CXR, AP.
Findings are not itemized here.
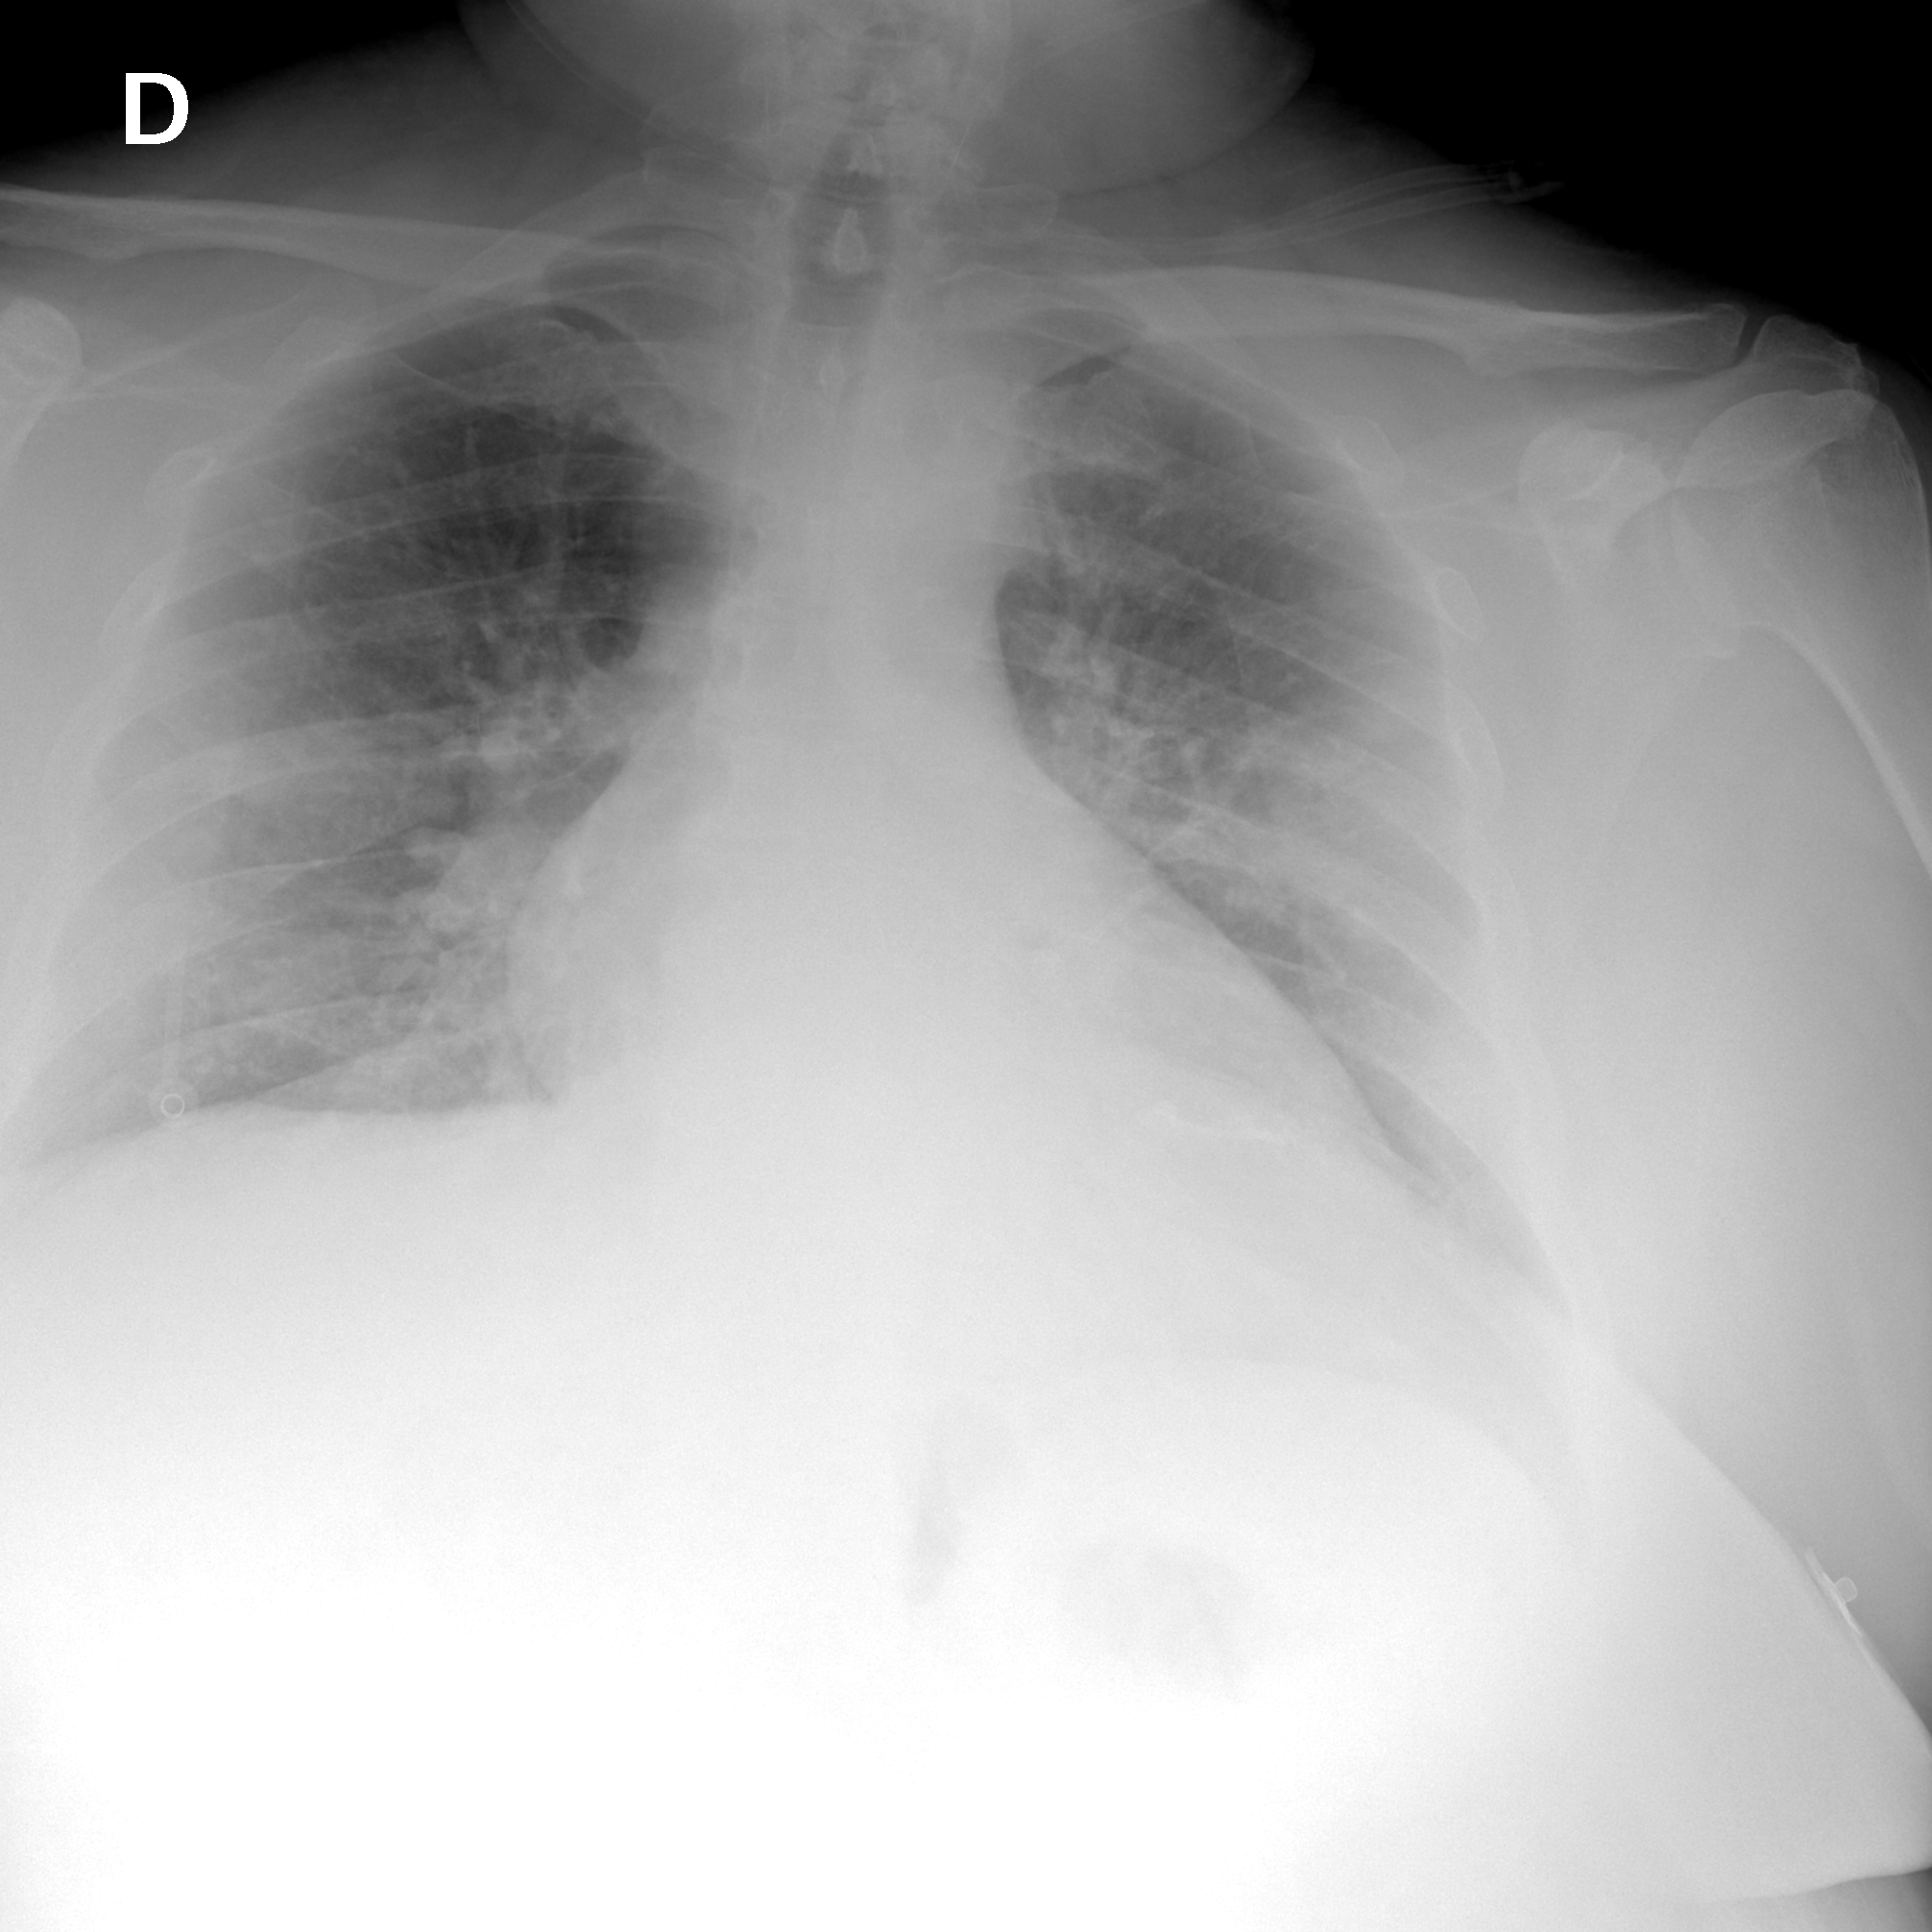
{
  "sars_cov_2_swab": "positive"
}